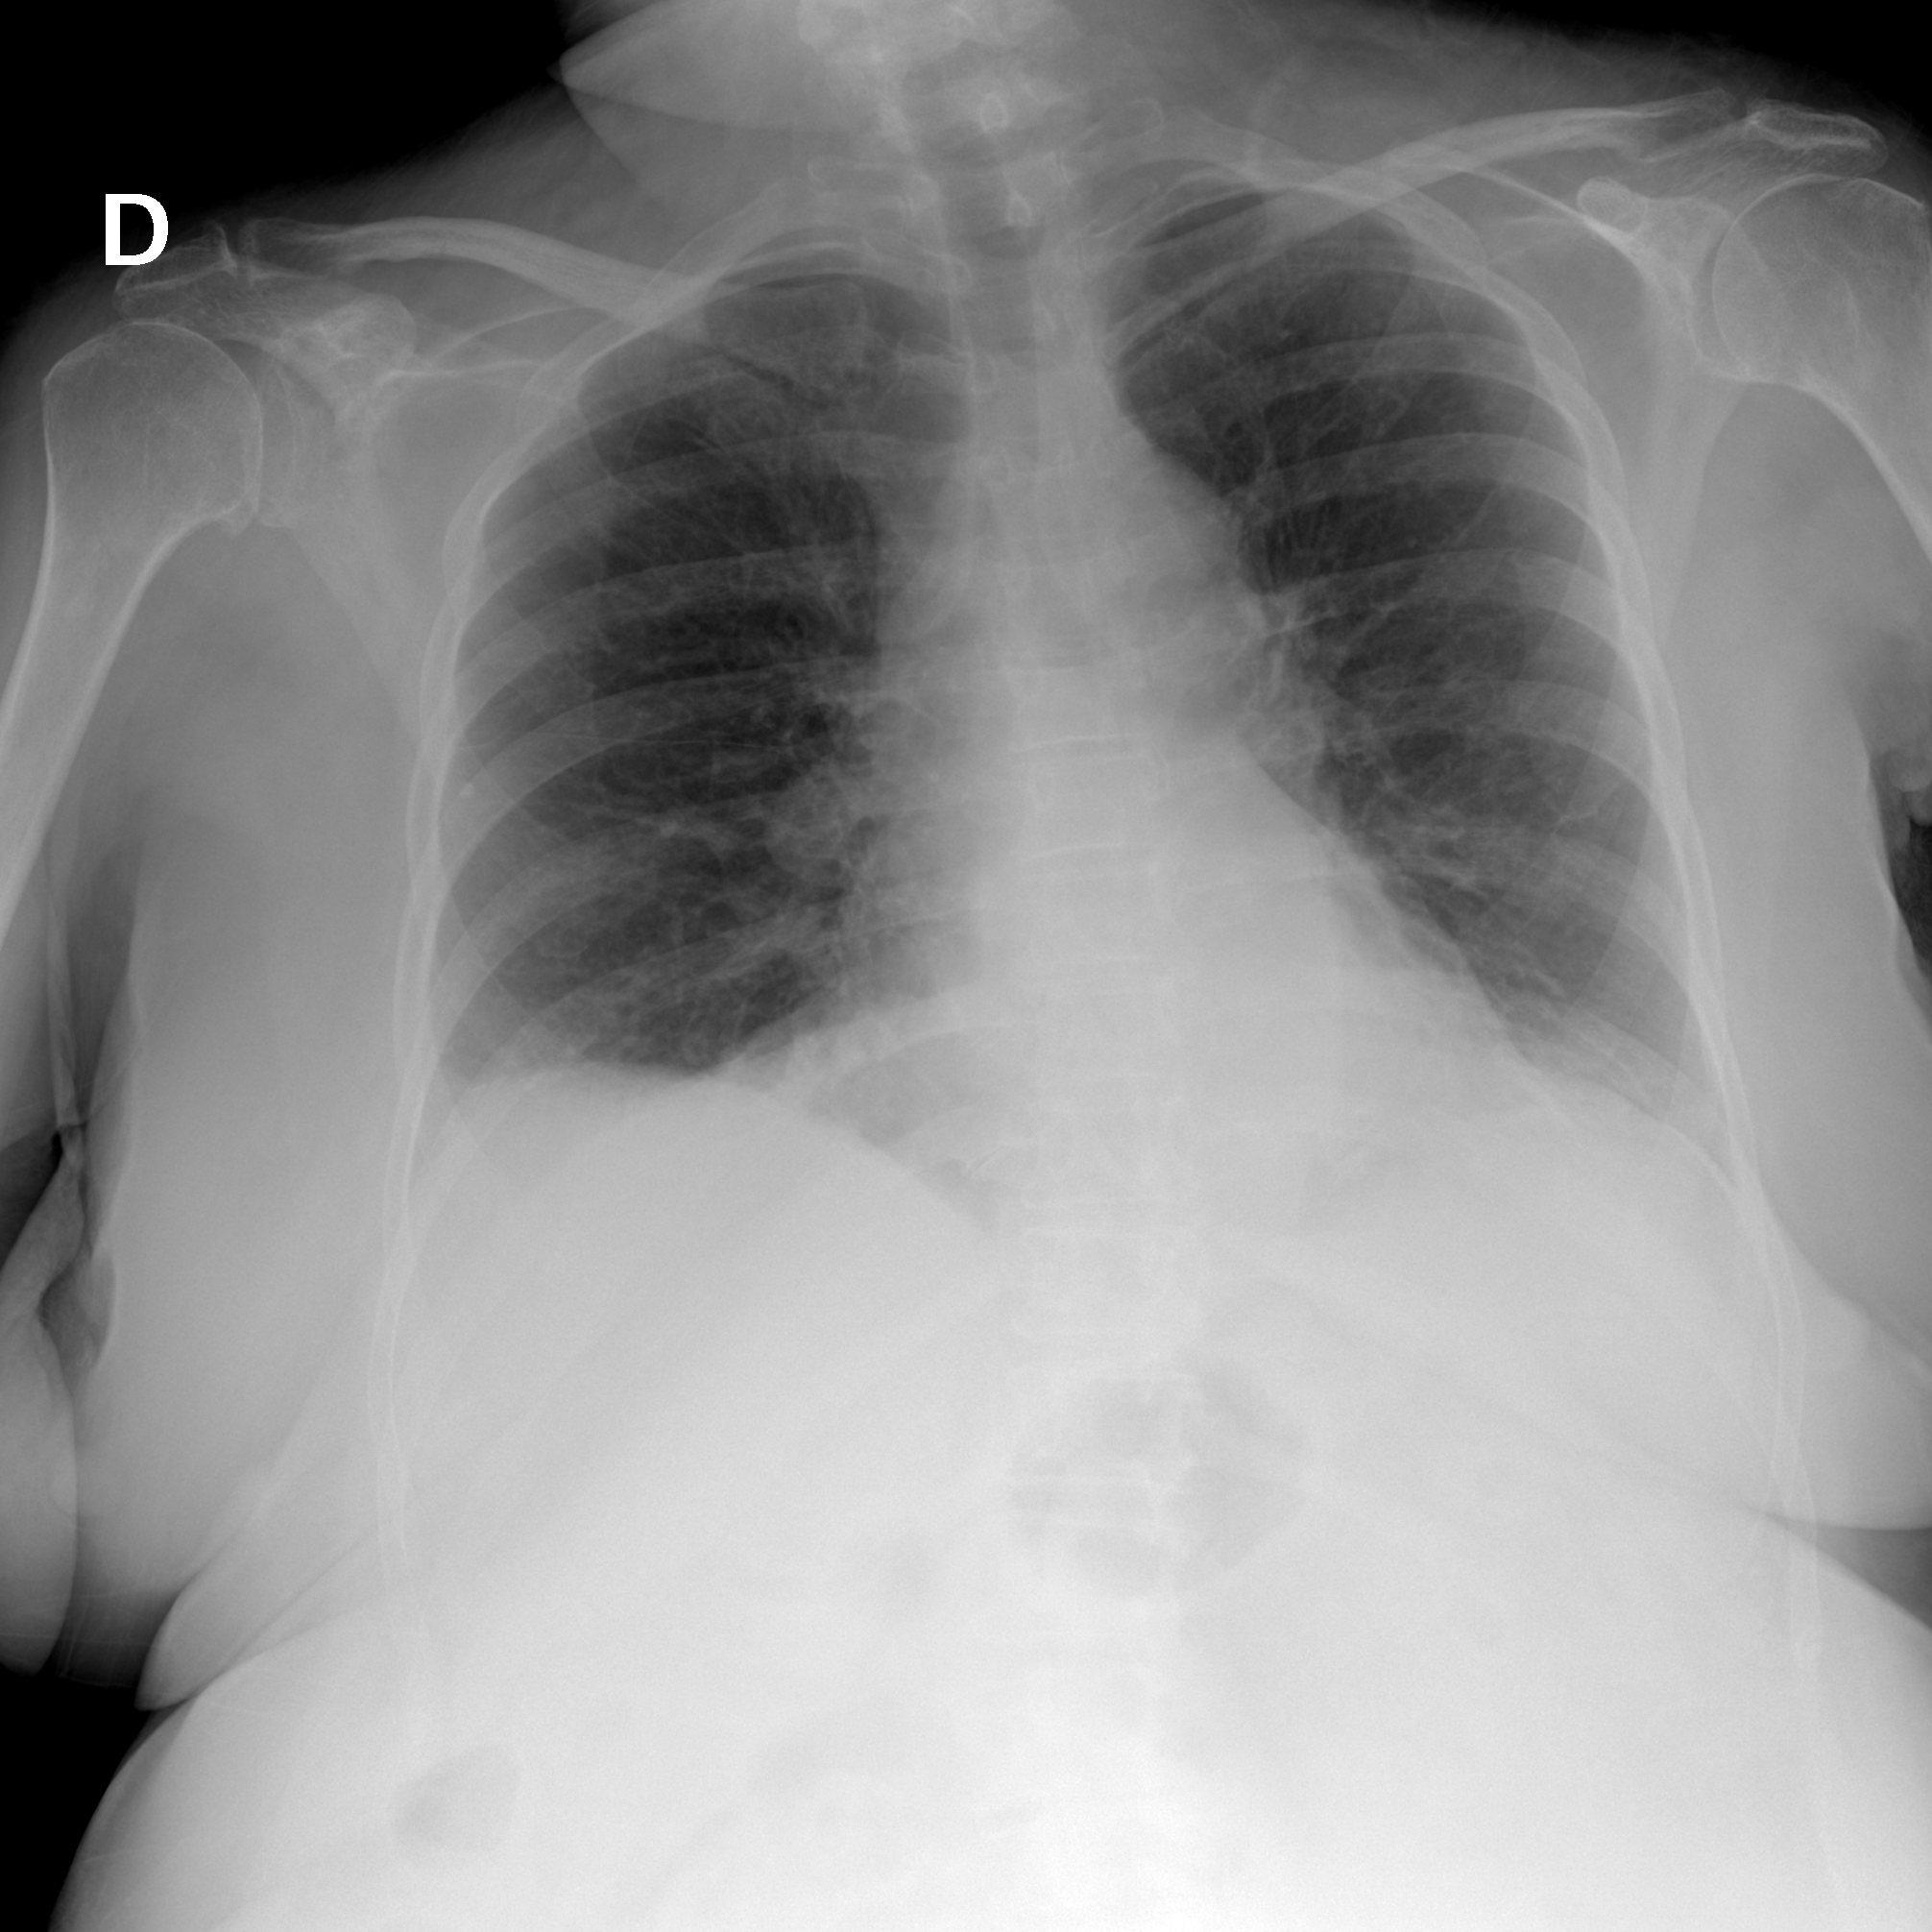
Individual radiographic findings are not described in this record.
Examination: chest radiograph
Projection: anteroposterior (AP)
COVID-19 swab: positive (virus detected)